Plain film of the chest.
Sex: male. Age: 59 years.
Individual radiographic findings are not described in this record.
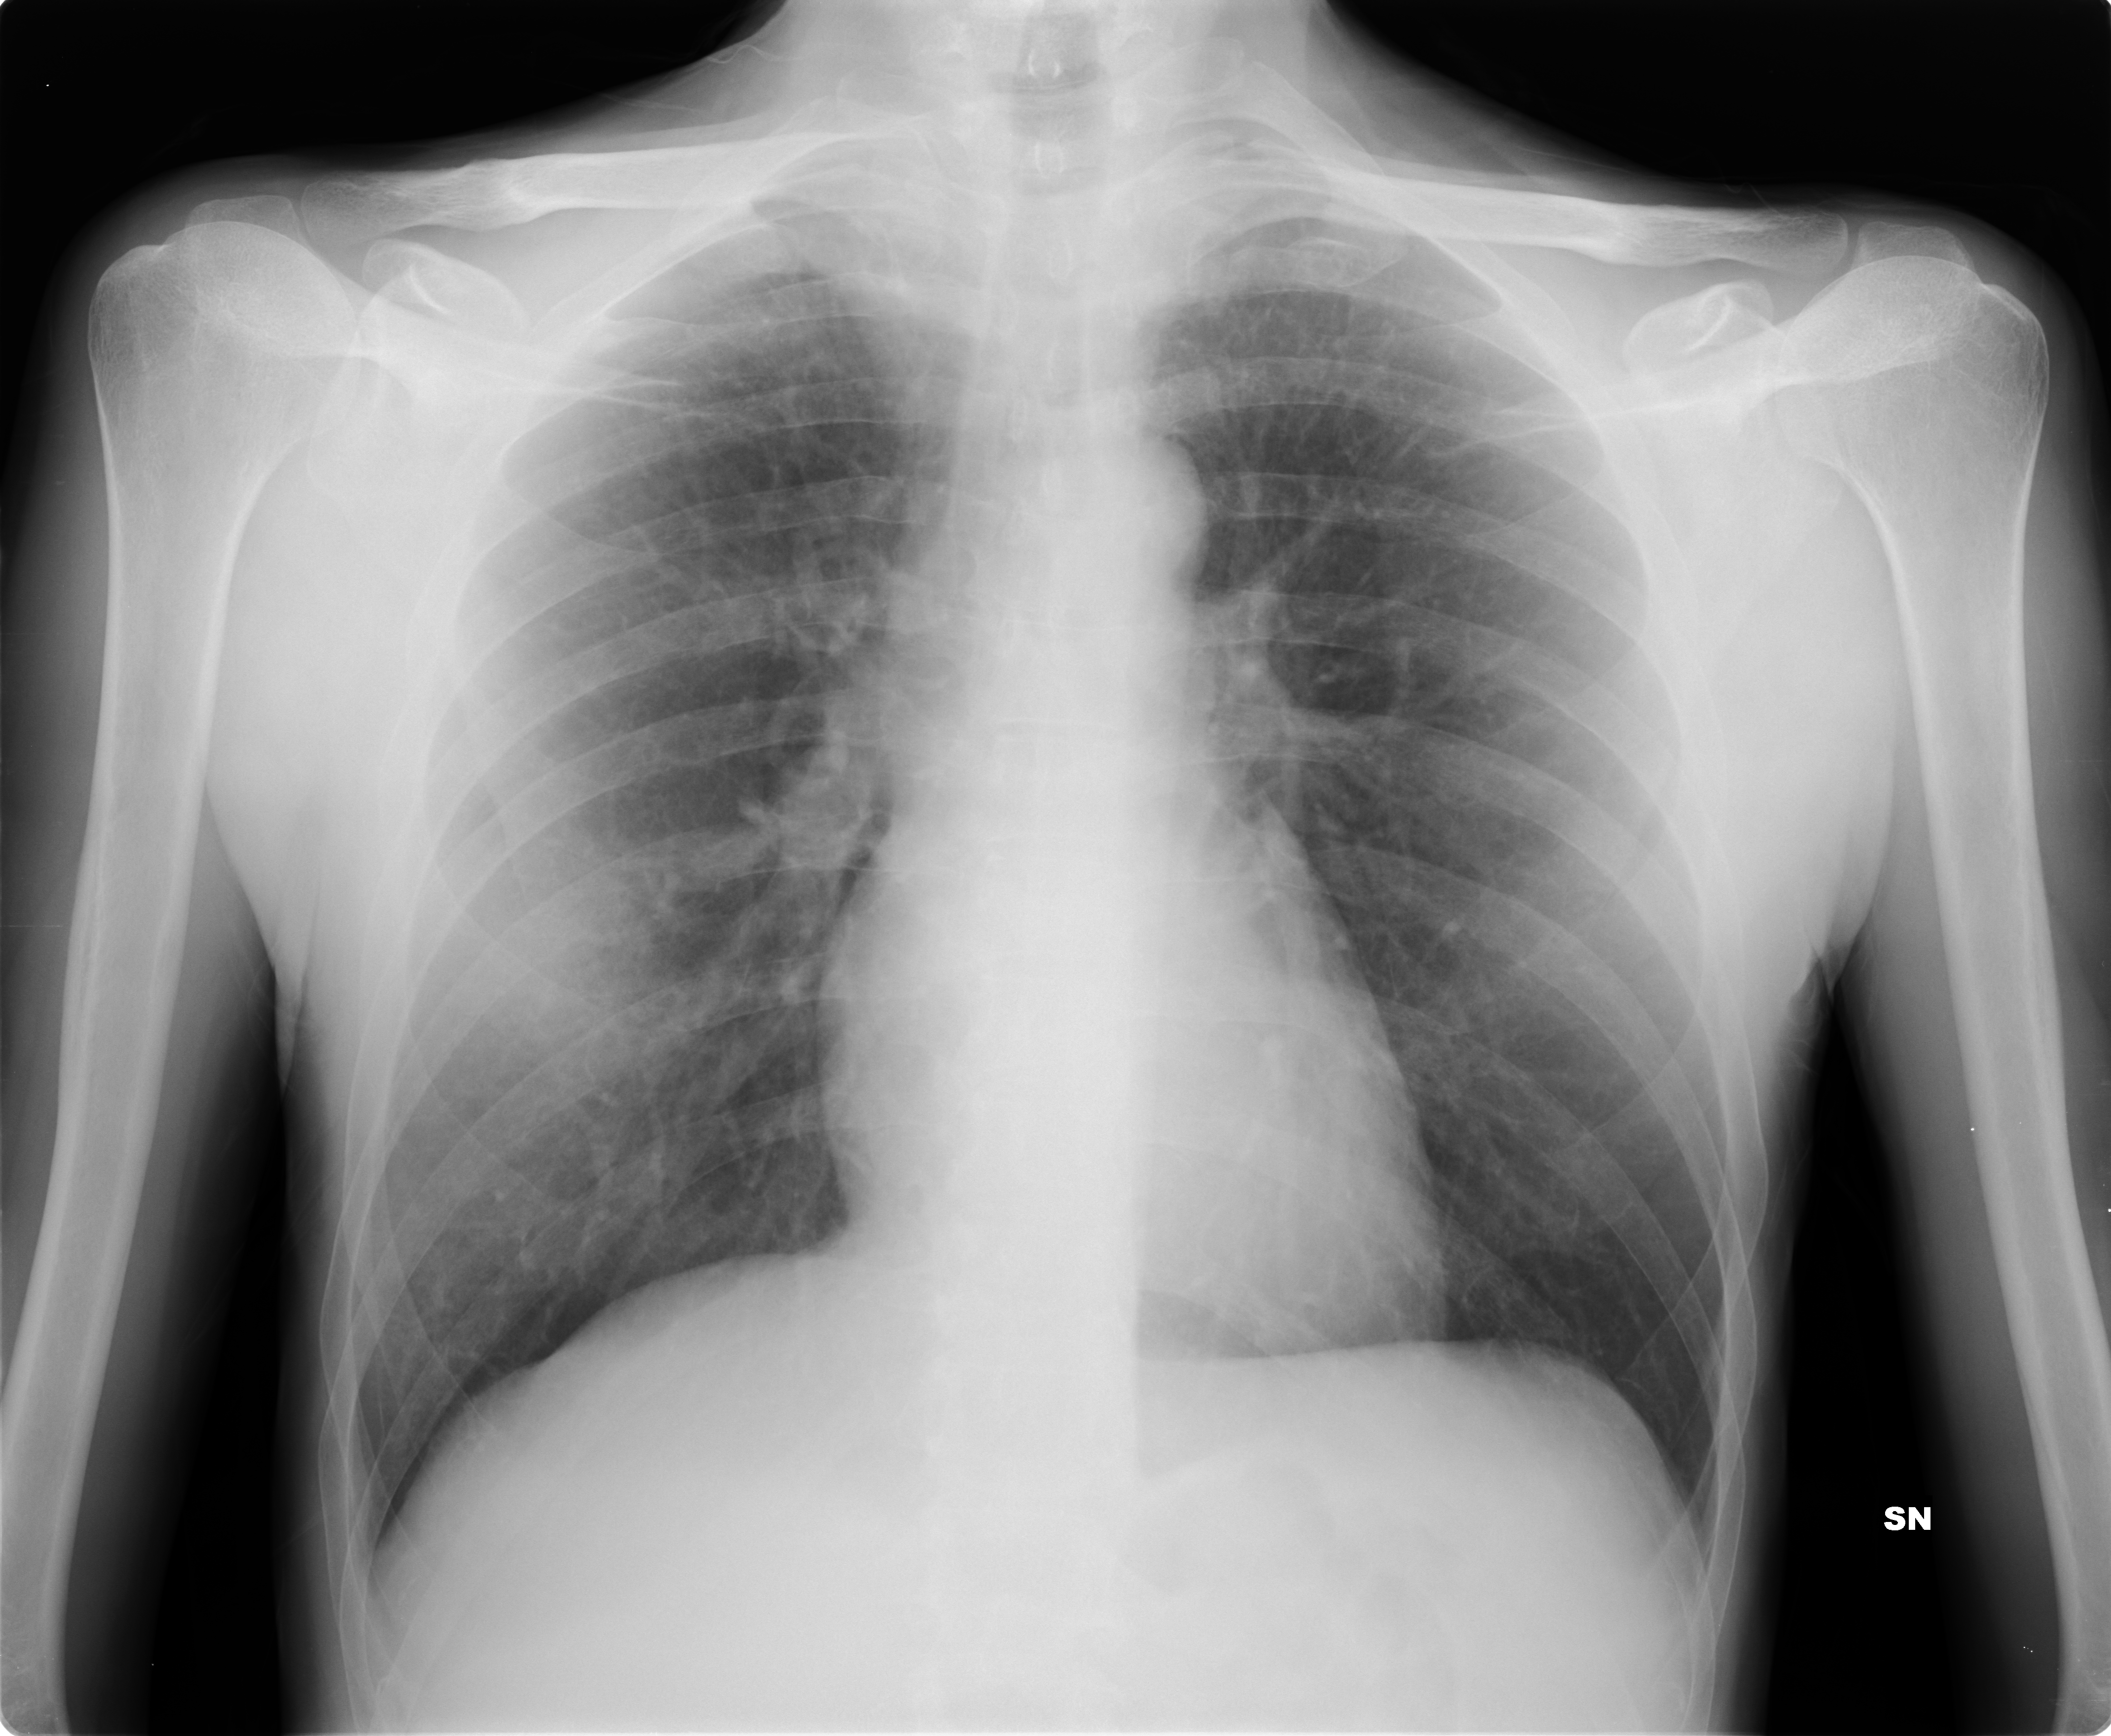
A radiological abnormality was recorded on review by radiologists.
A nasopharyngeal swab confirmed SARS-CoV-2 infection in this patient.